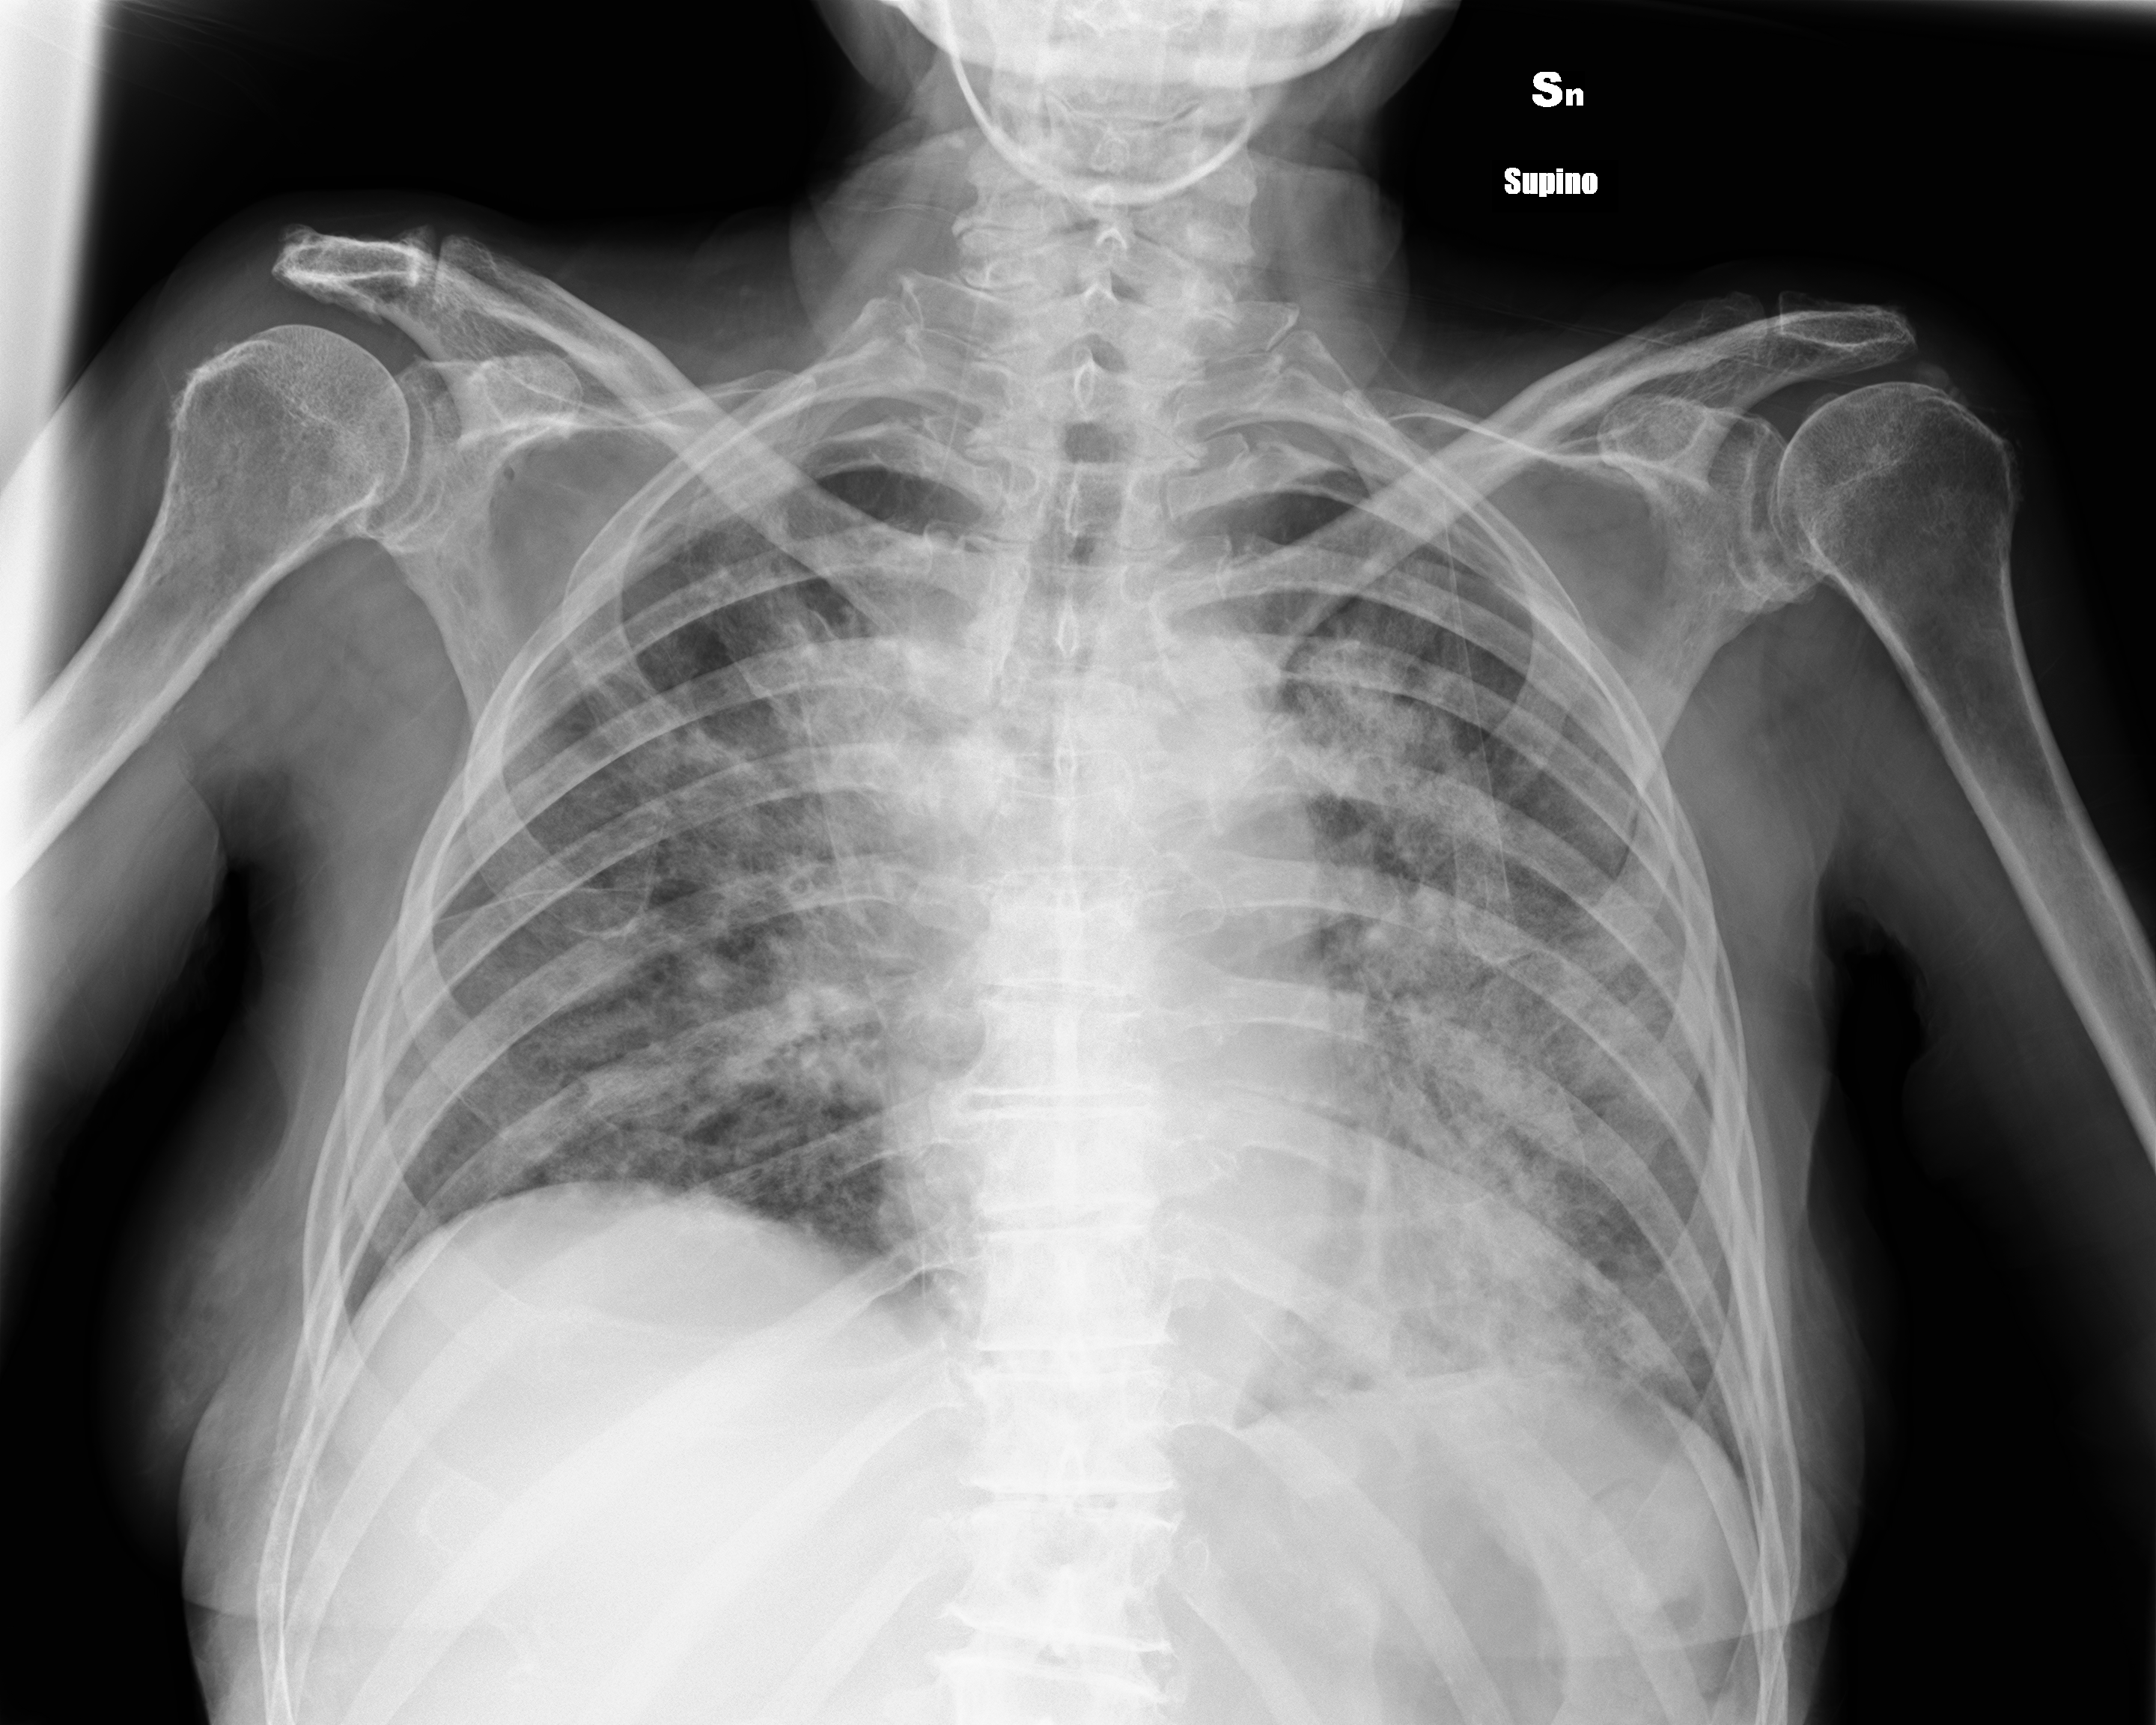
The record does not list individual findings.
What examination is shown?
Examination: chest radiograph.
Laboratory testing of a nasopharyngeal swab was positive for SARS-CoV-2.